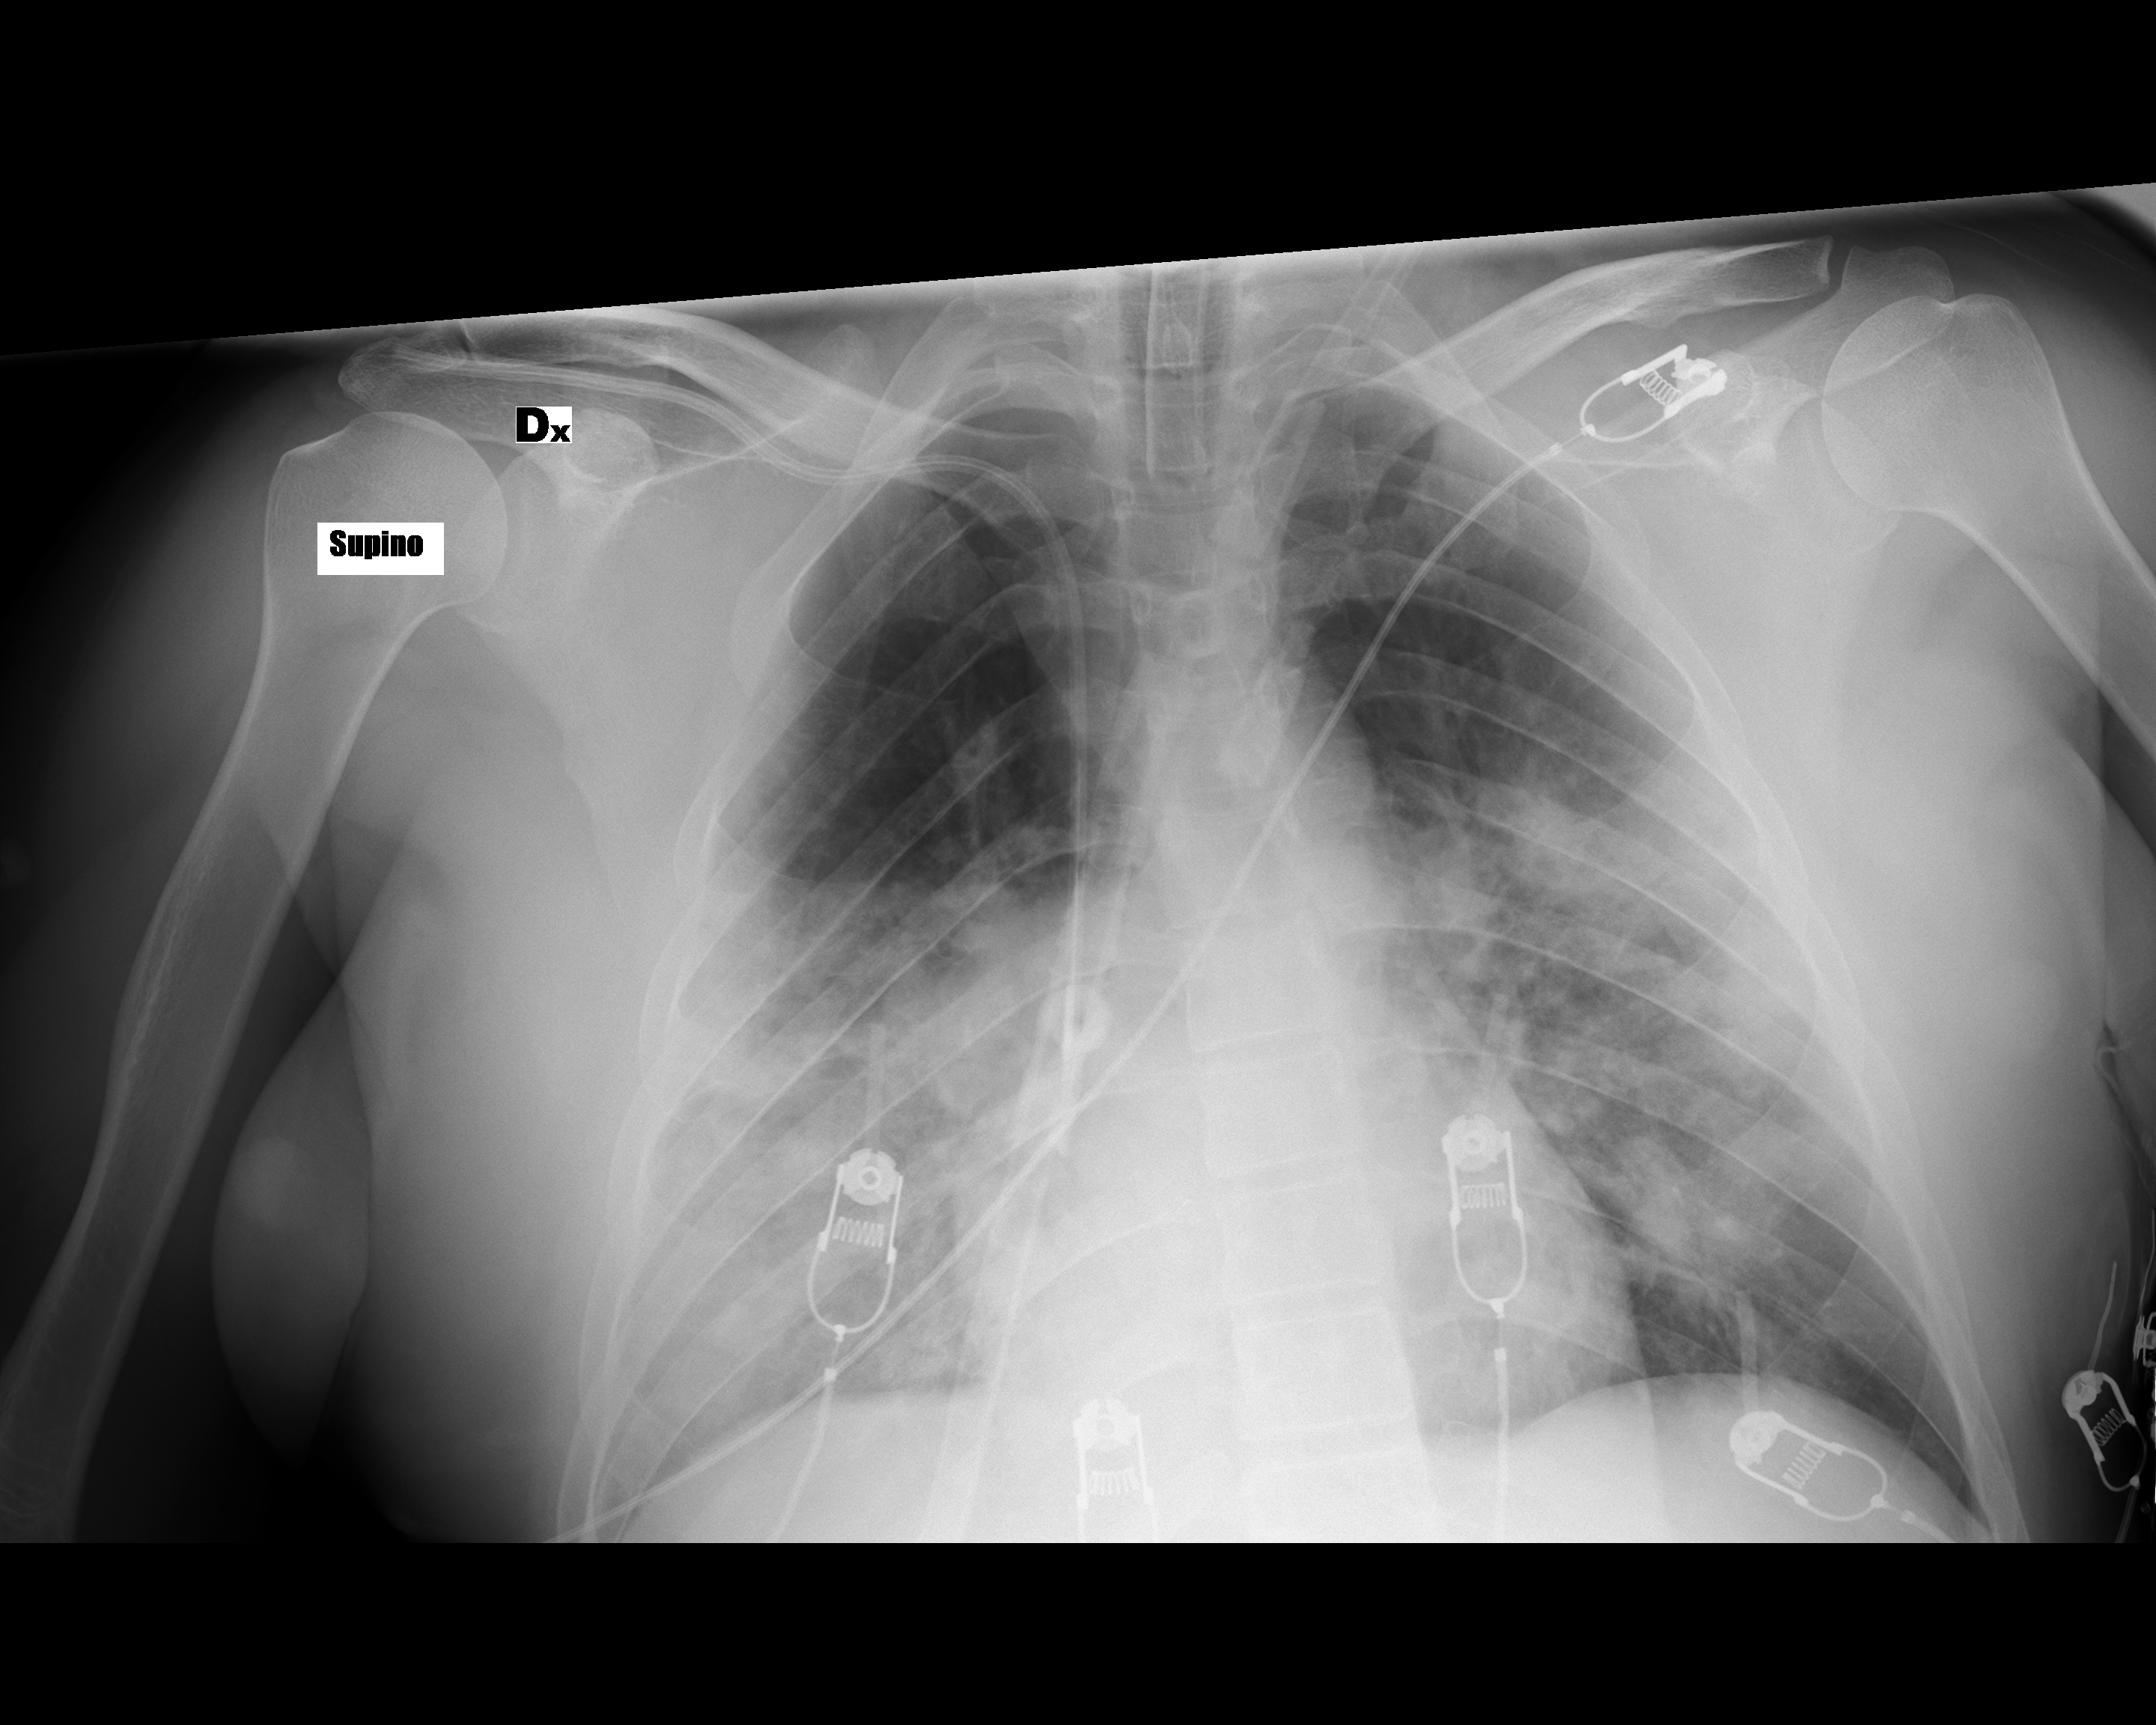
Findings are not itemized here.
Radiograph of the thorax.
The nasopharyngeal swab was positive for SARS-CoV-2.